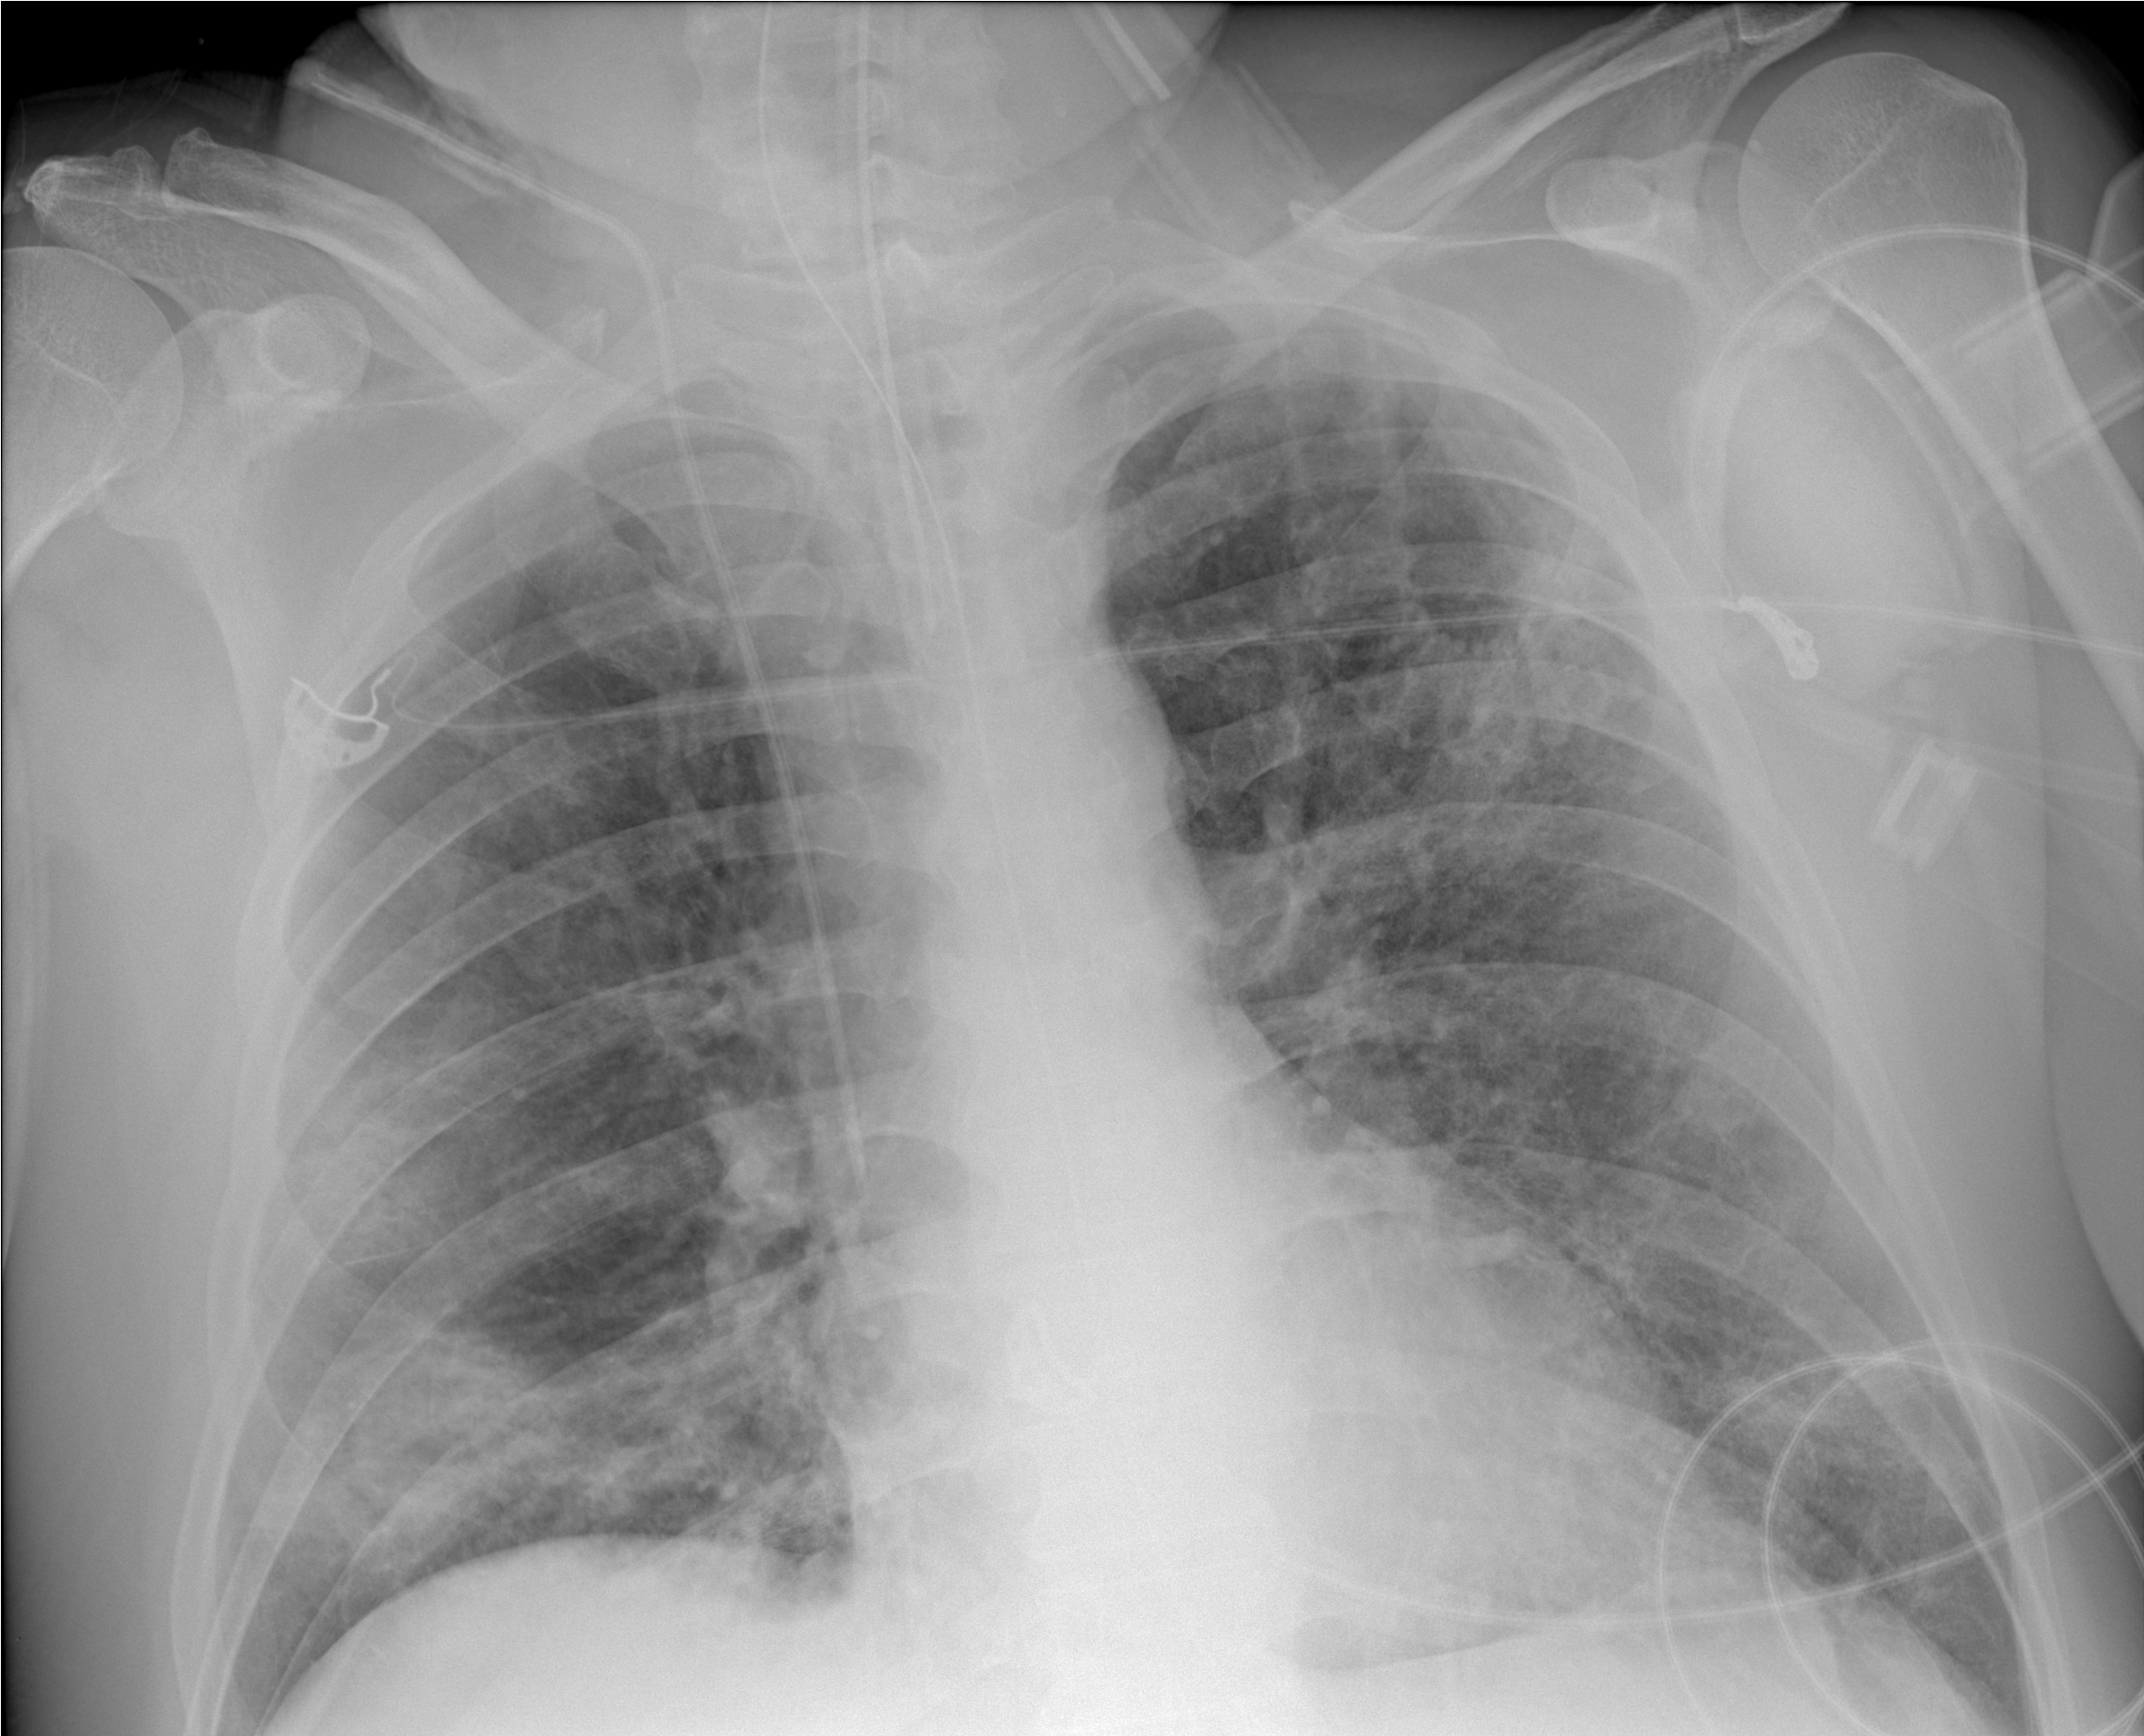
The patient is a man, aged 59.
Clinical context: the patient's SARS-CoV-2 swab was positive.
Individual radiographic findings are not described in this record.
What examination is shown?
Radiograph of the thorax, anteroposterior (AP) projection.
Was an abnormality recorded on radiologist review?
Yes. On radiologist review, at least one radiological finding was present.